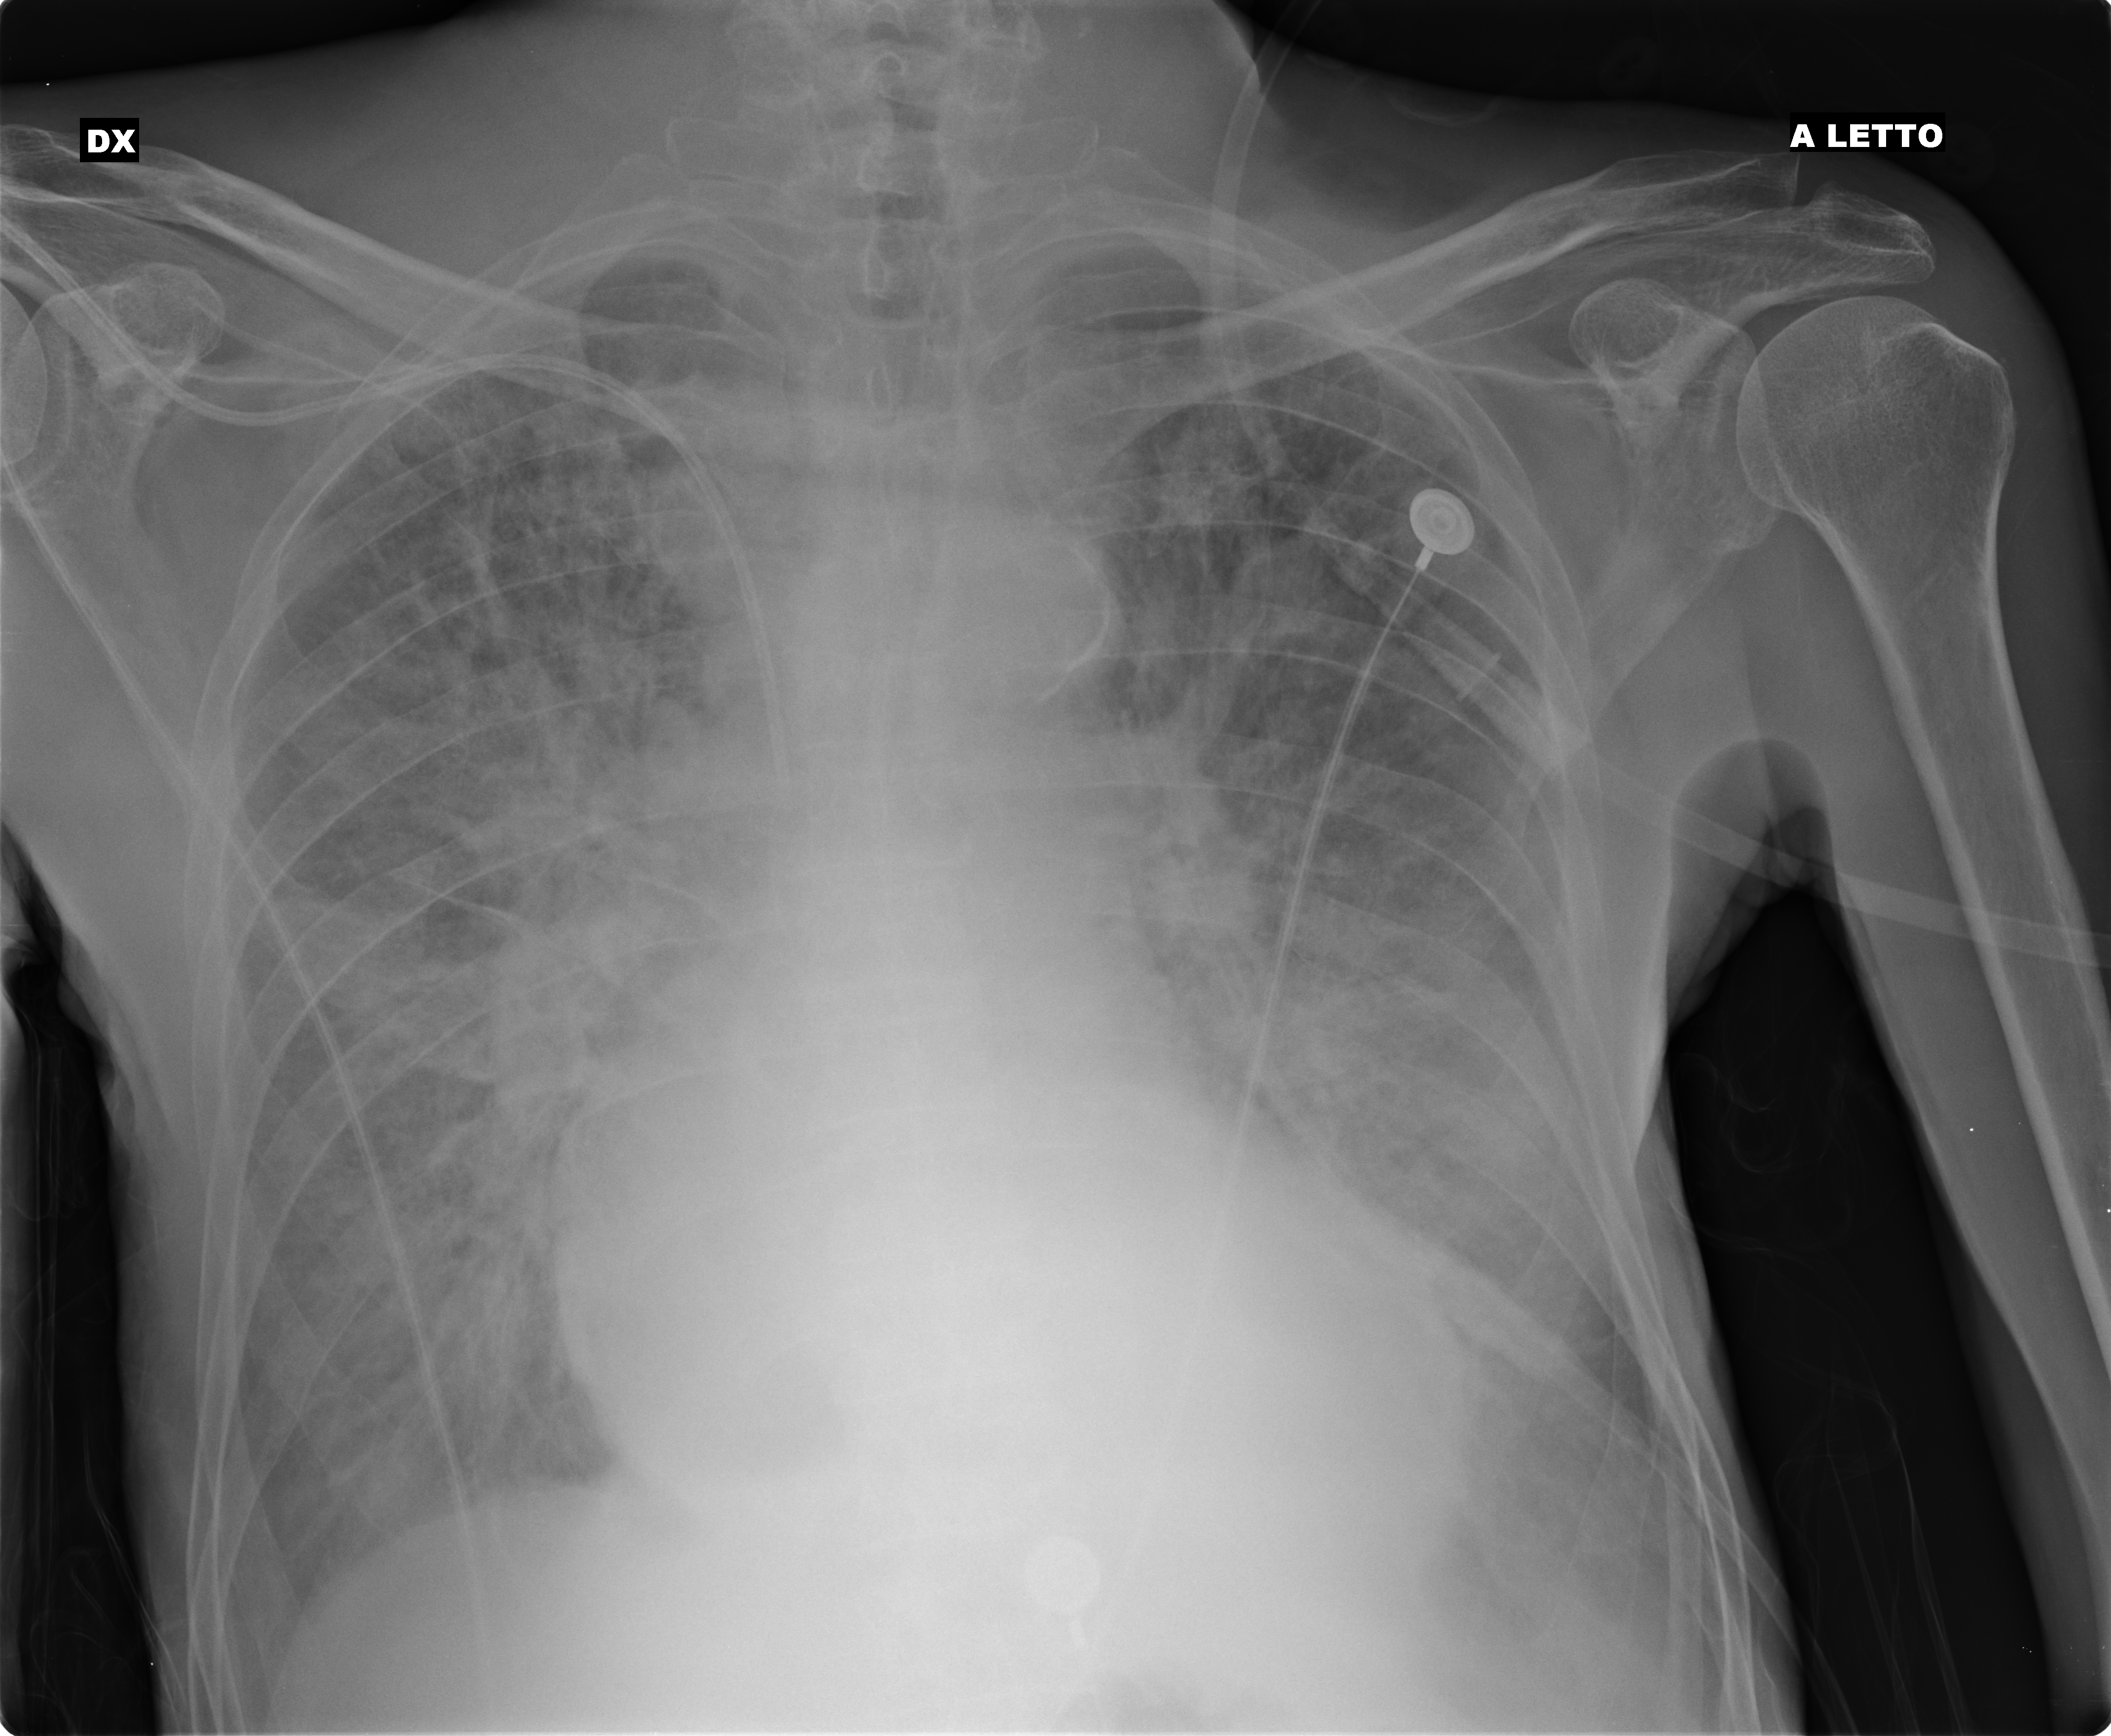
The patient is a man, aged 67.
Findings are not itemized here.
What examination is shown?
Chest radiograph.
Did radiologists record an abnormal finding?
Yes. Radiologists recorded an abnormal finding.
A nasopharyngeal swab did not detect SARS-CoV-2 in this patient.